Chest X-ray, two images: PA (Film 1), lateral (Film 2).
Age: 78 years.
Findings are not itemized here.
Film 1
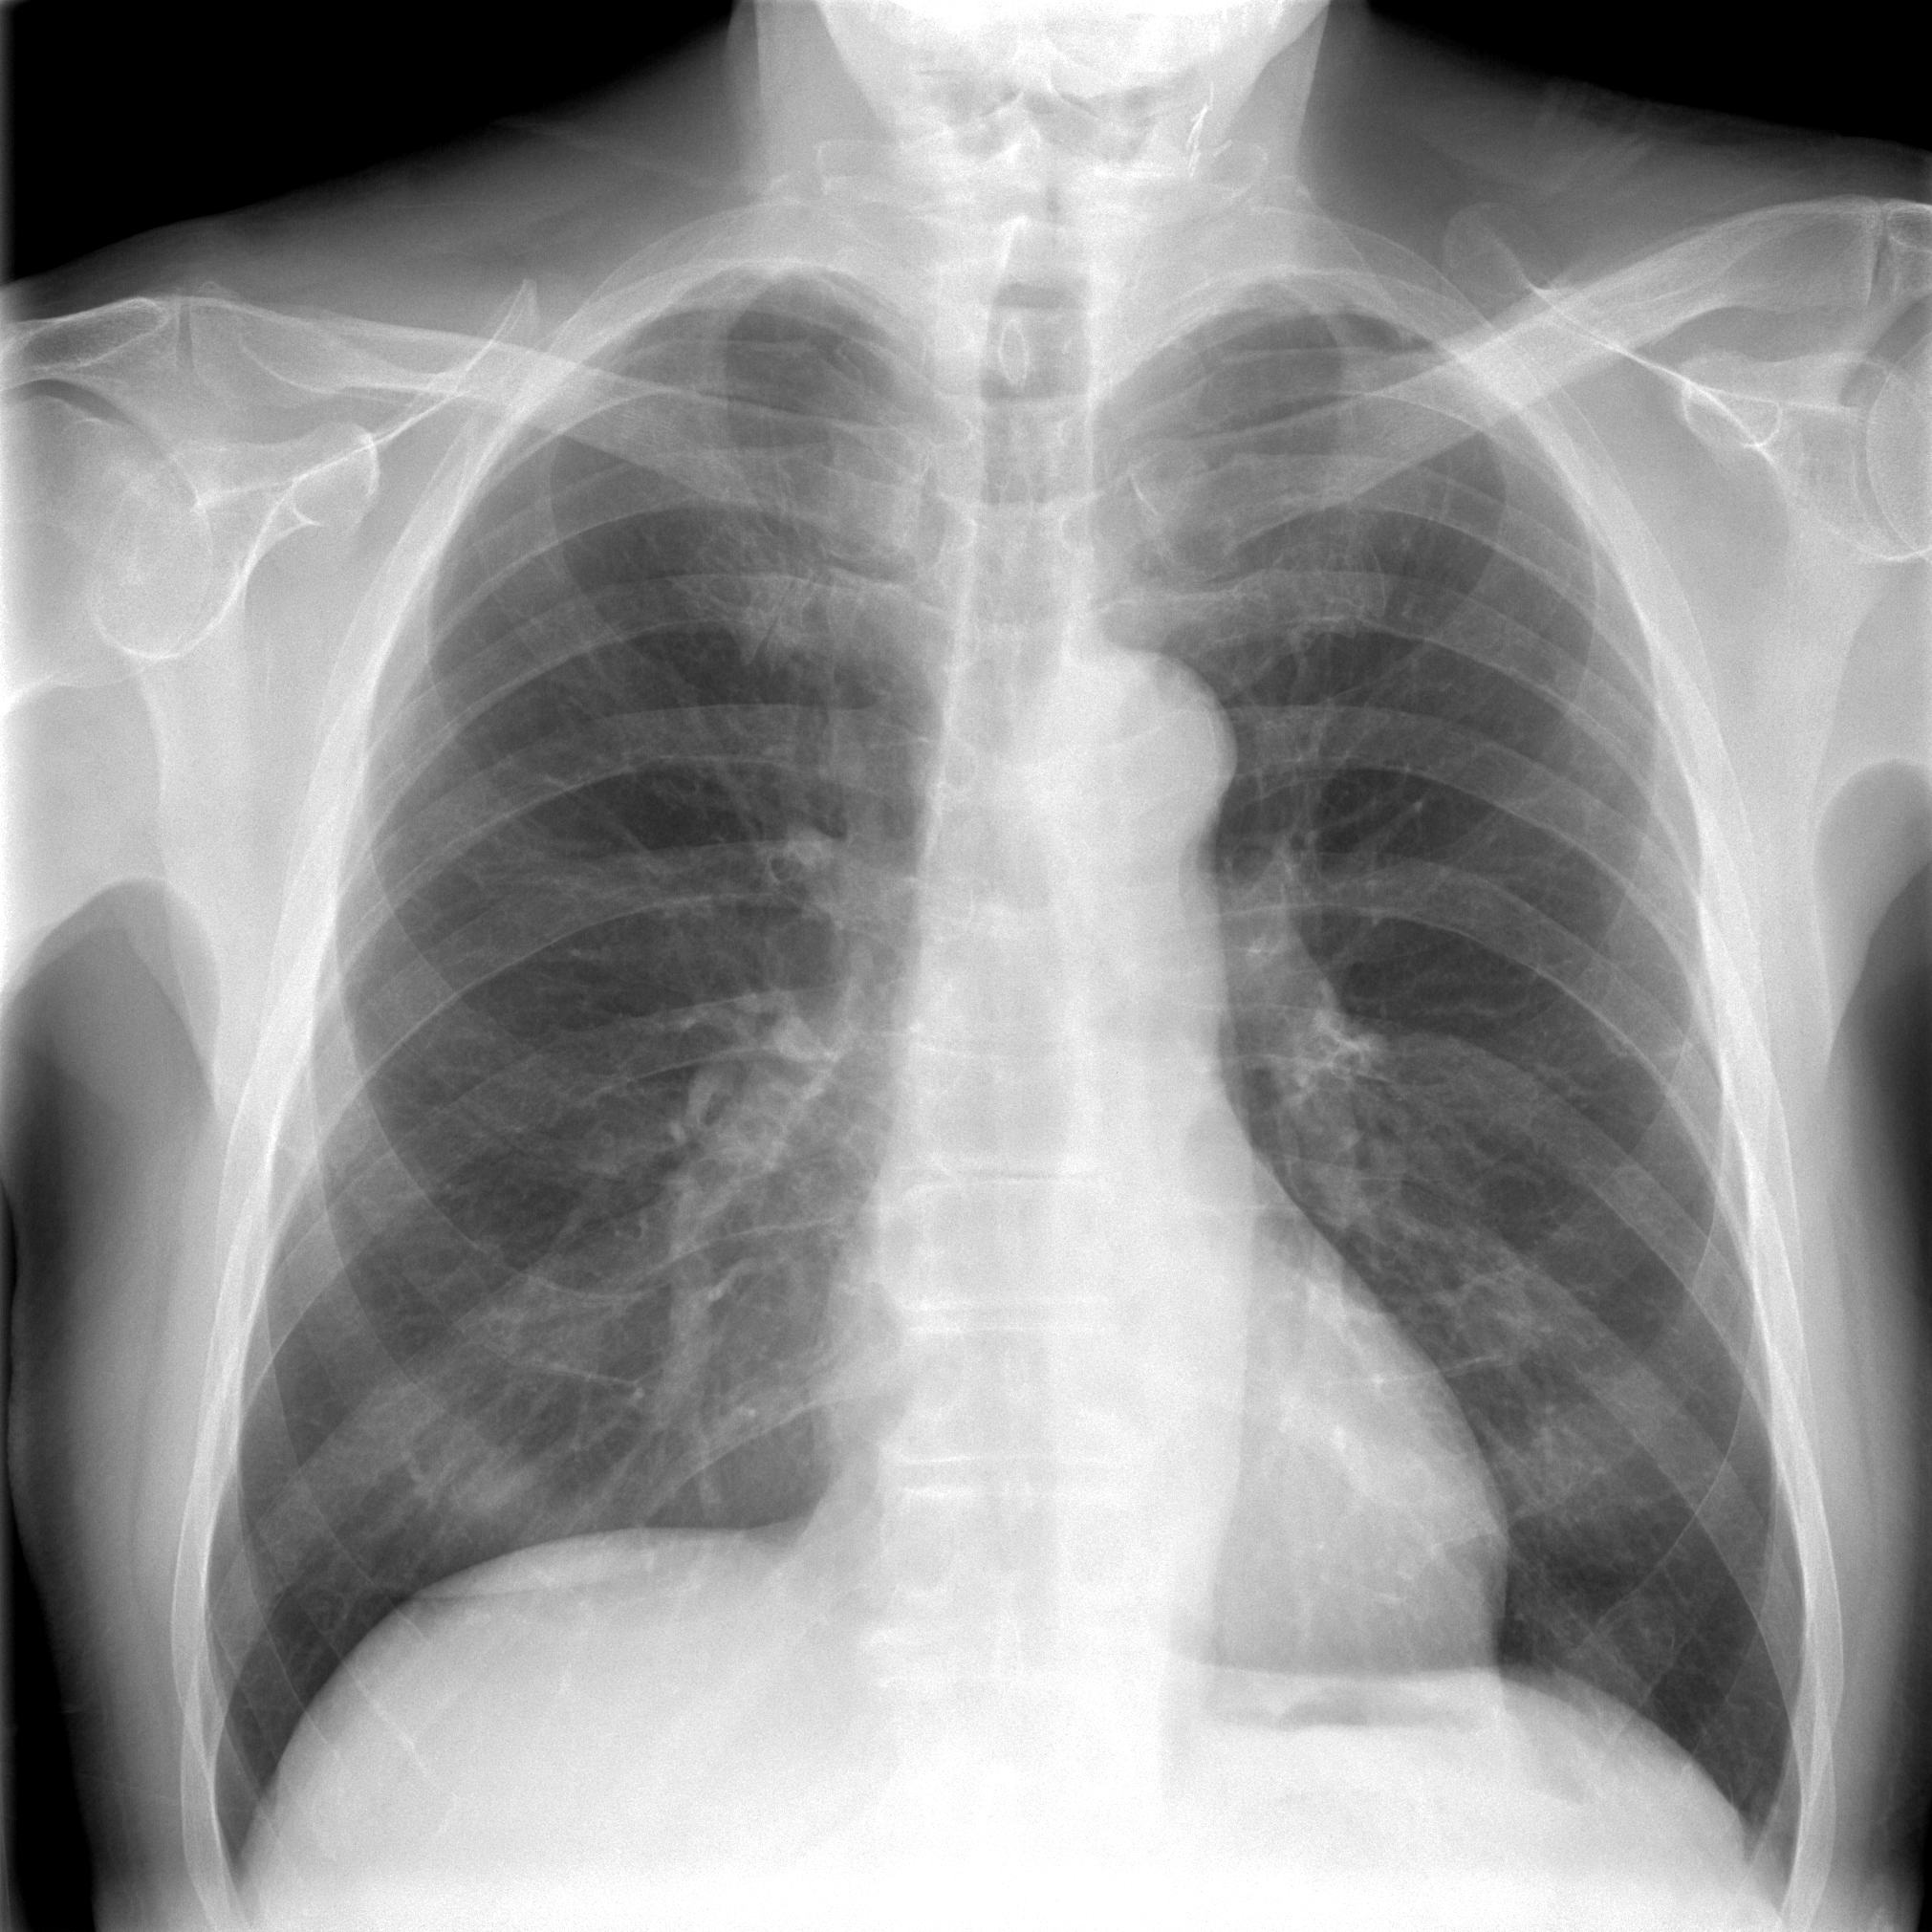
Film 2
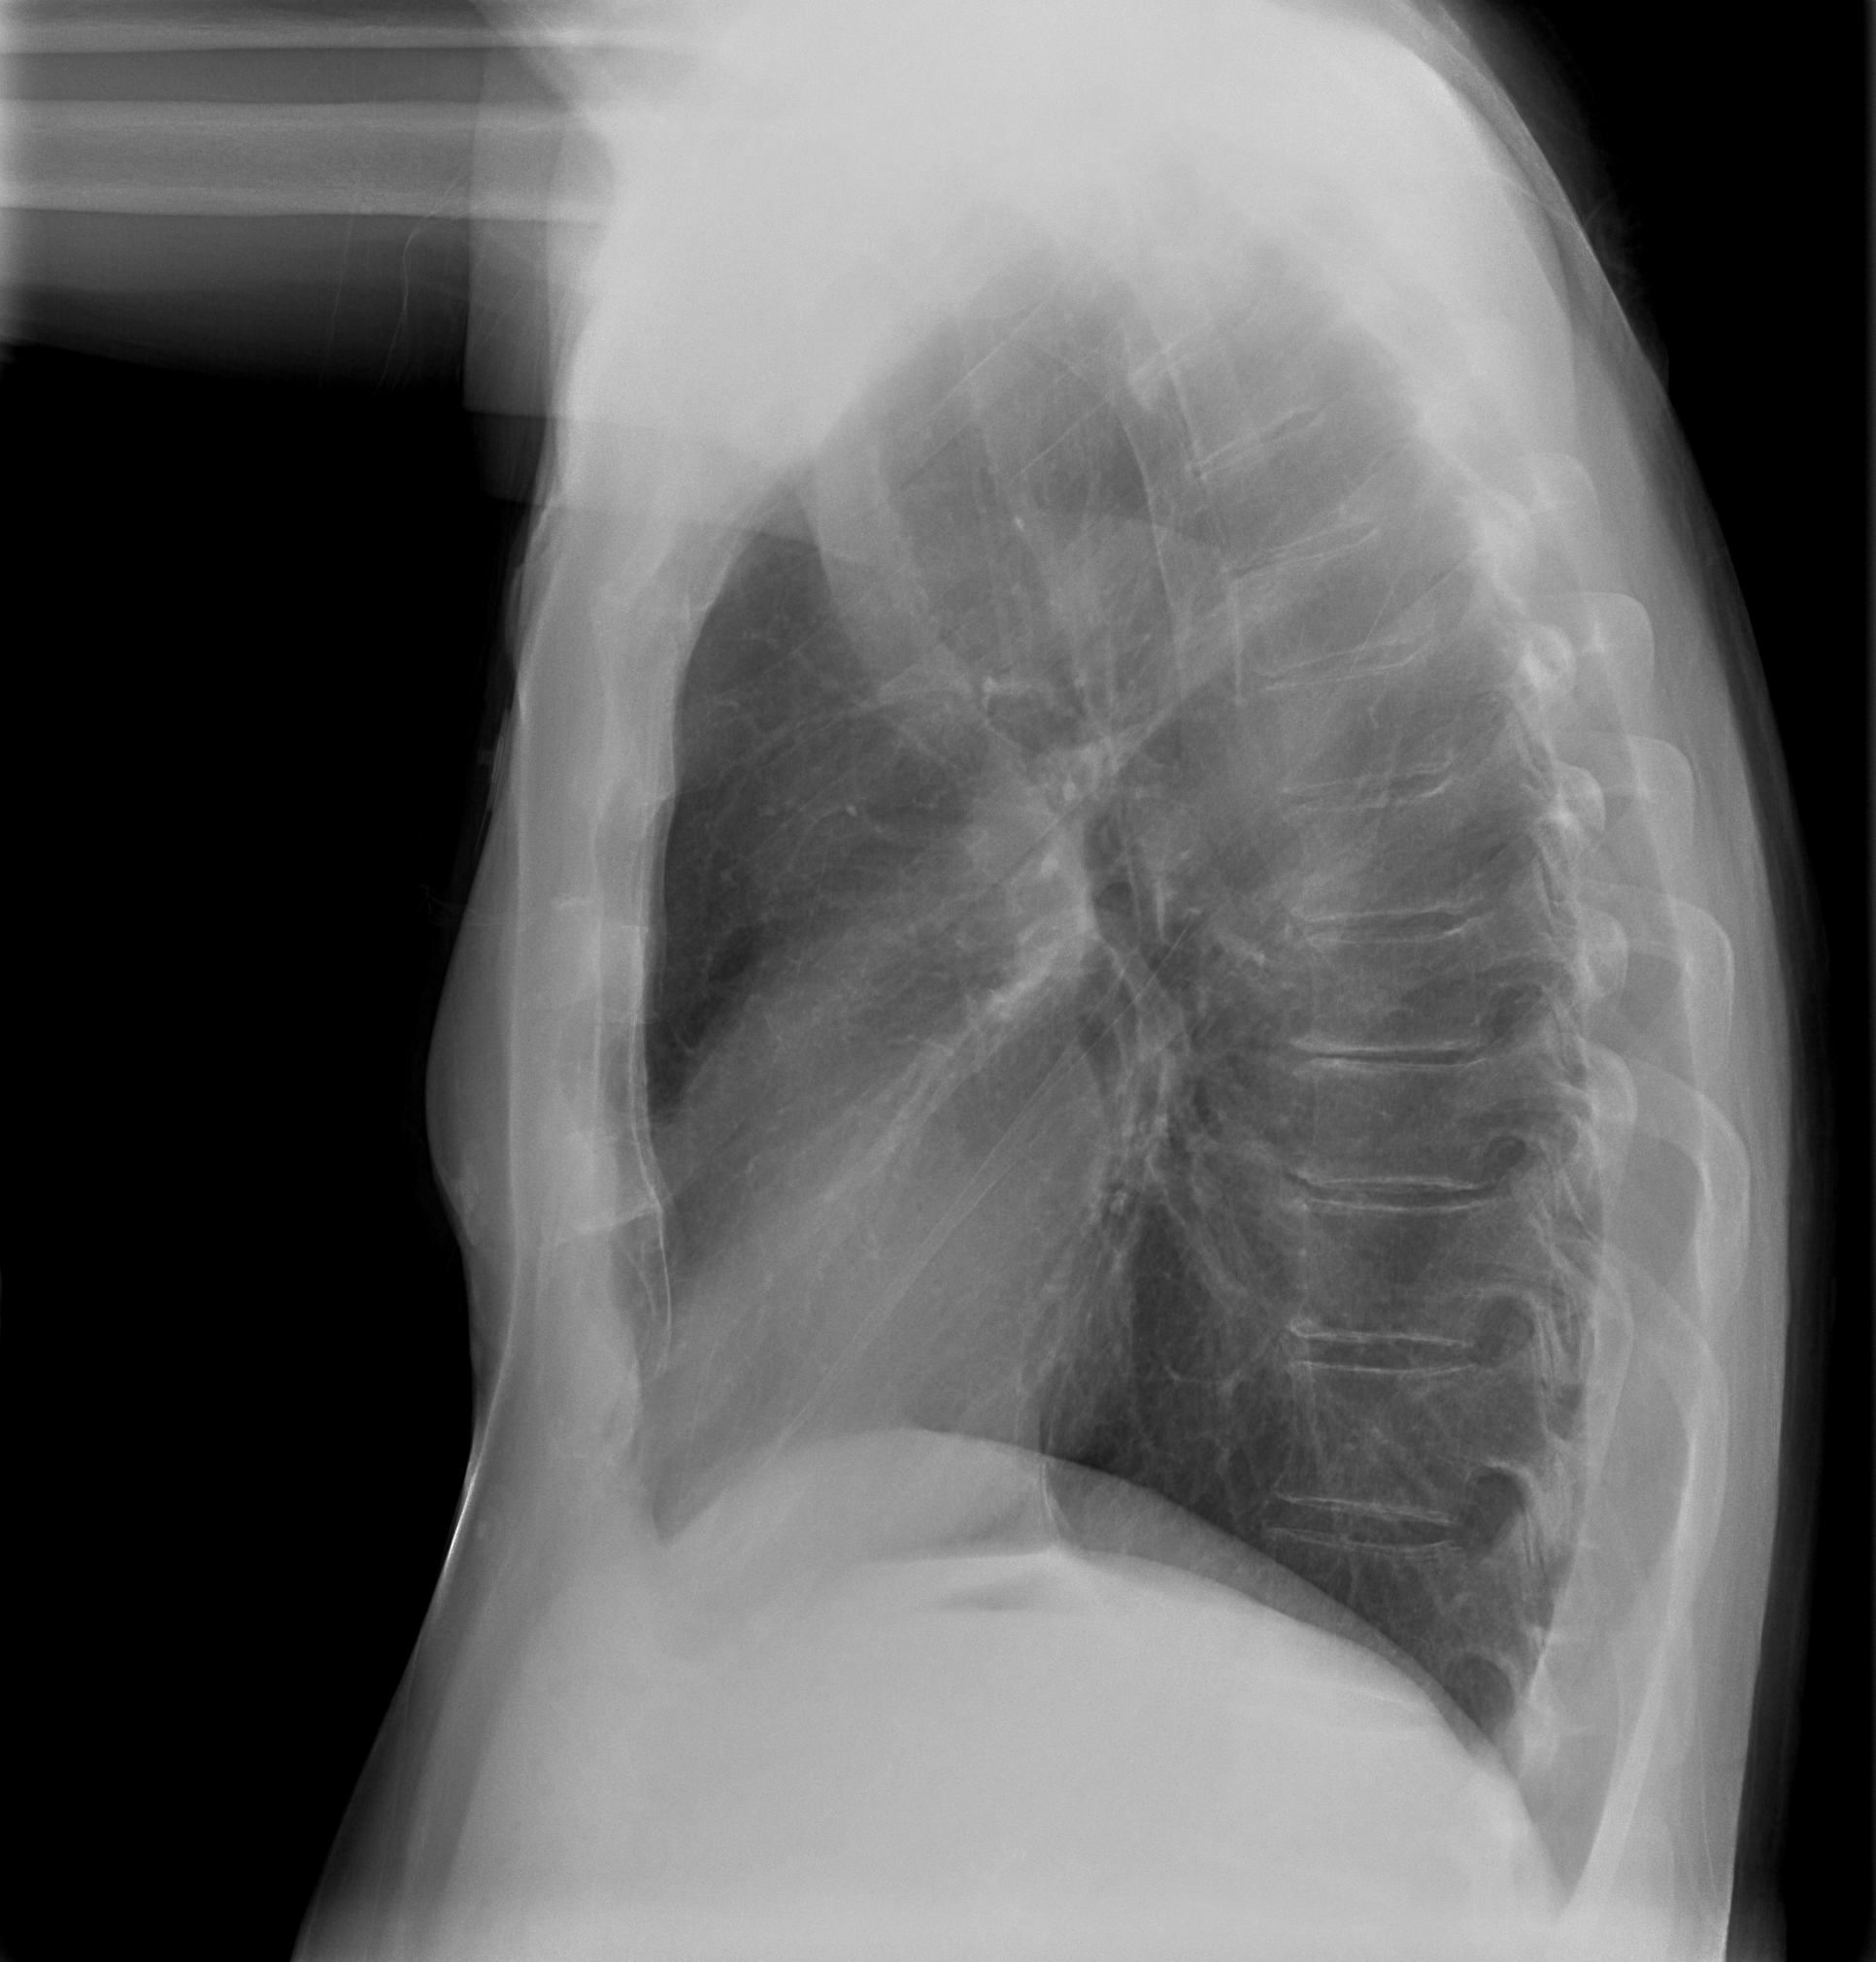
{"patient_sex": "male", "sars_cov_2_swab": "positive (virus detected)", "finding_label": "no apparent lung finding recorded"}